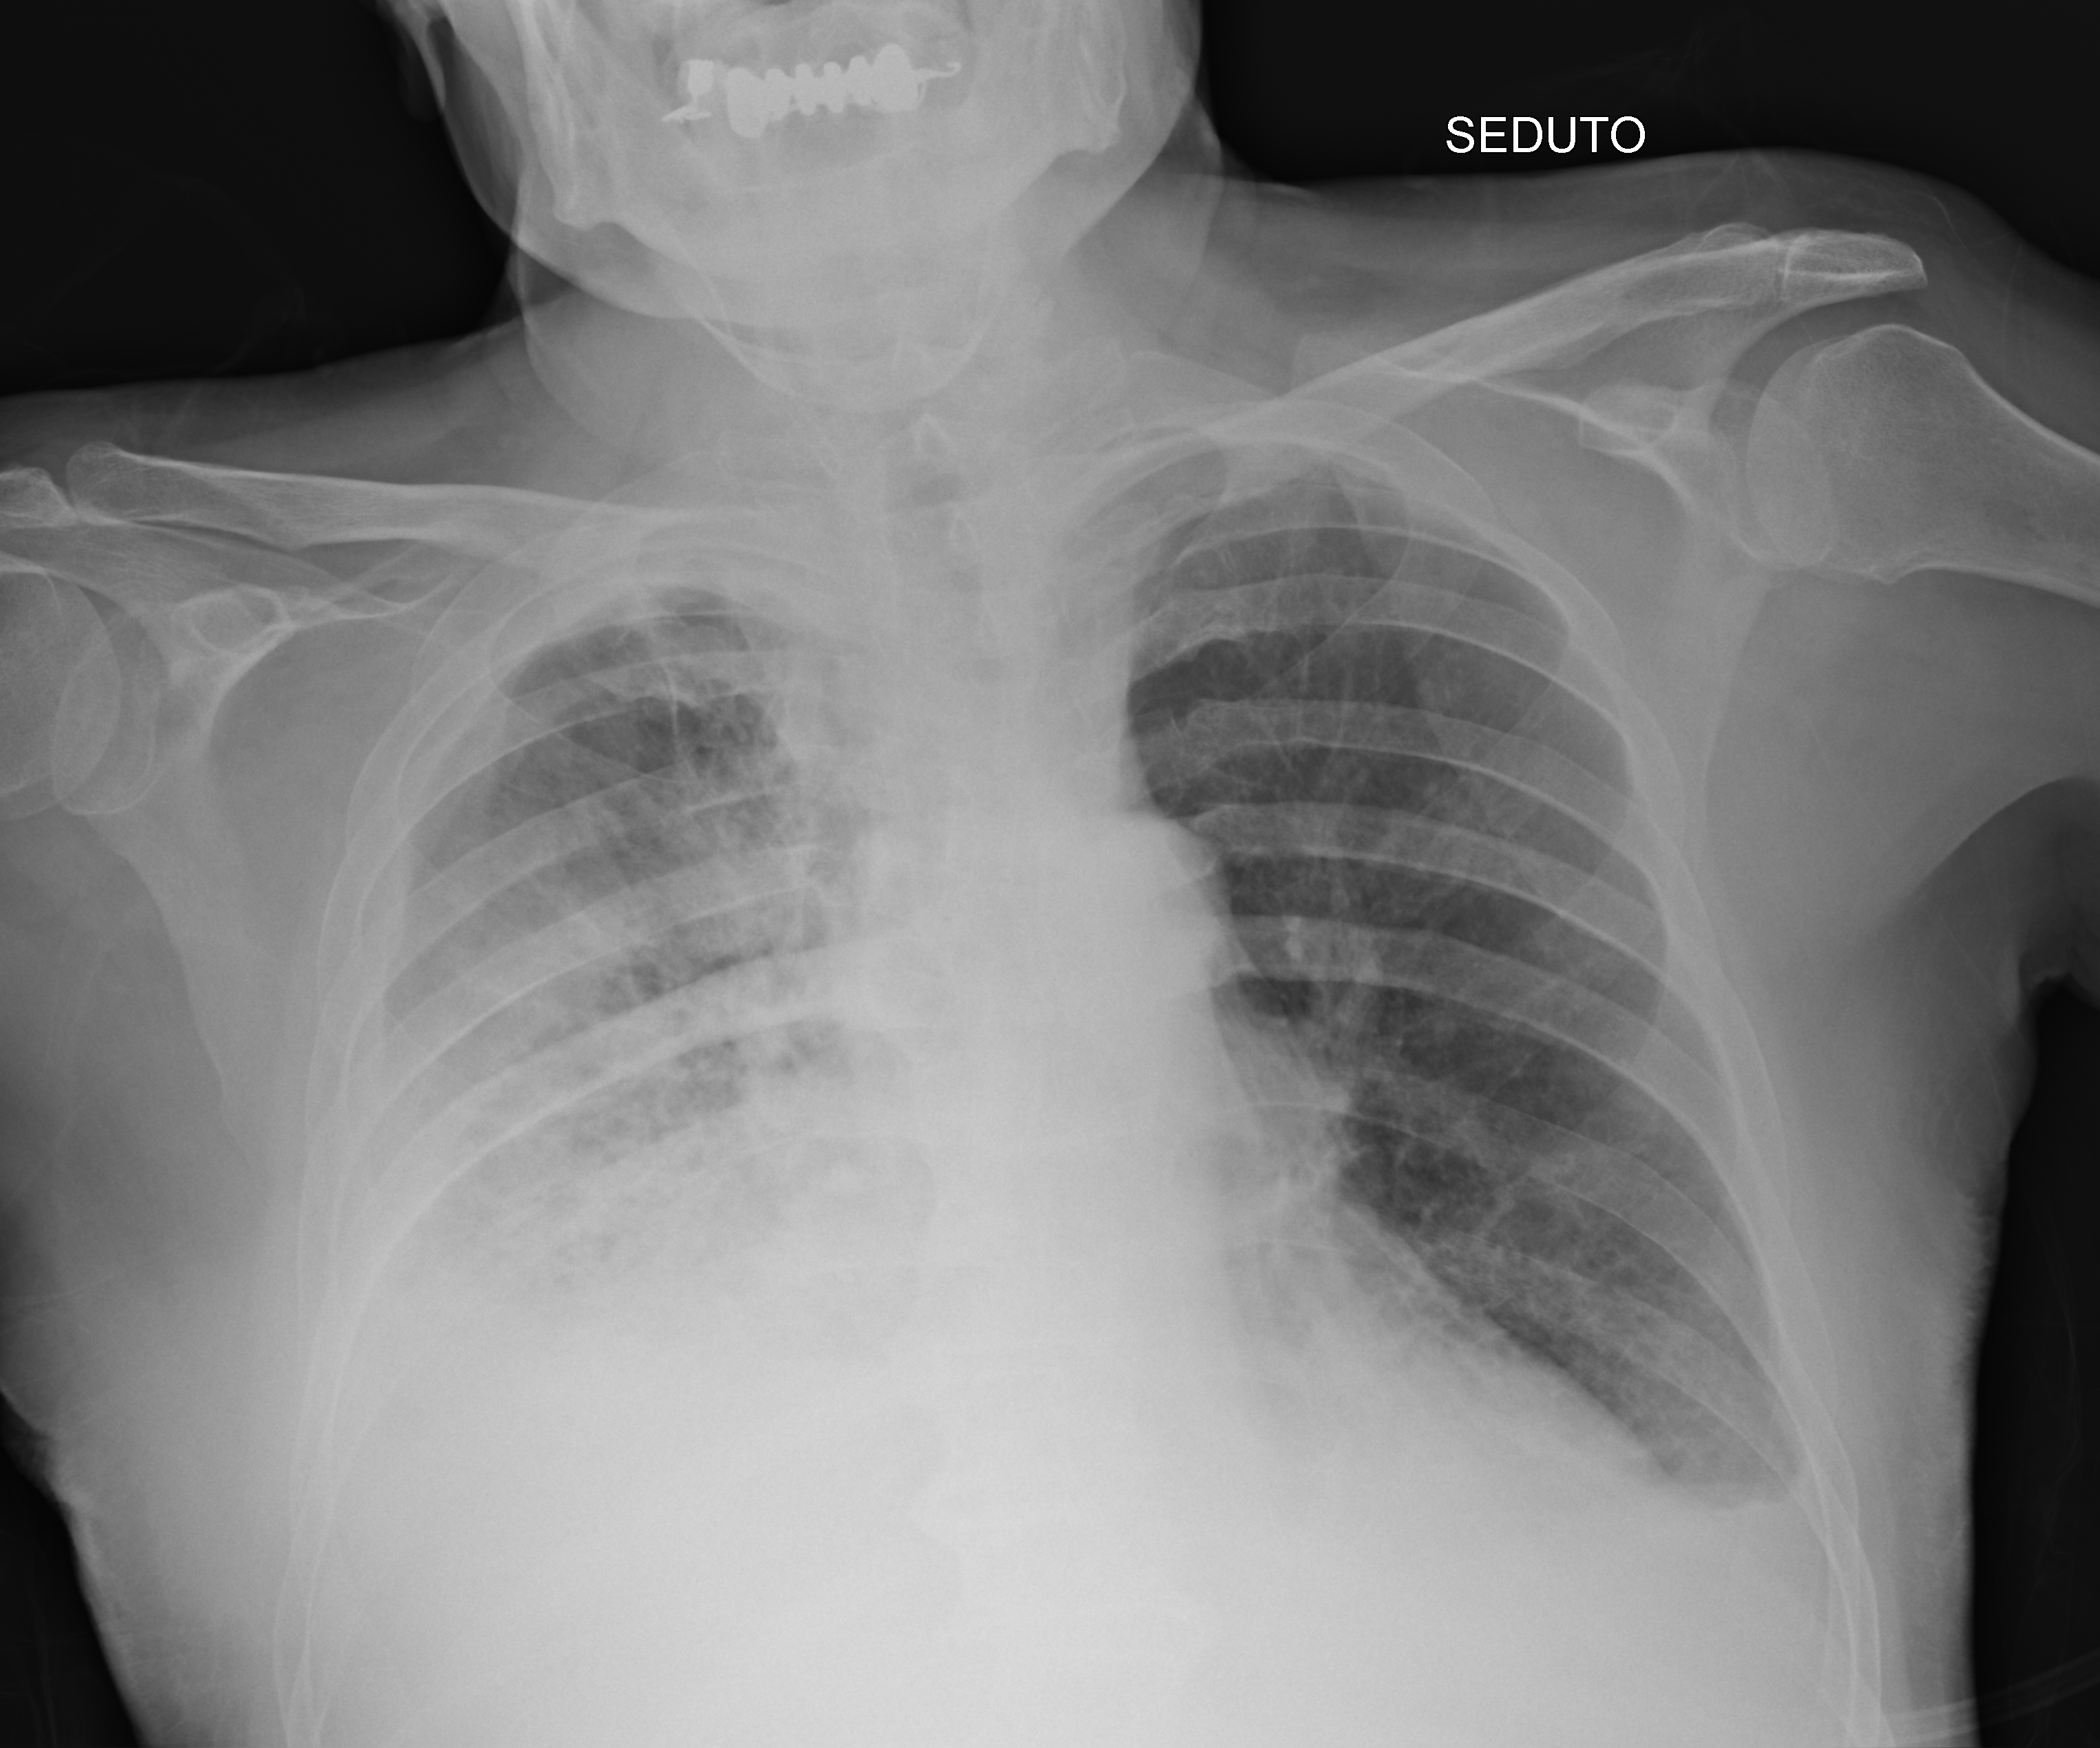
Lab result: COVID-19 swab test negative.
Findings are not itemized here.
Chest X-ray, AP projection.
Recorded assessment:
Abnormal (finding recorded).